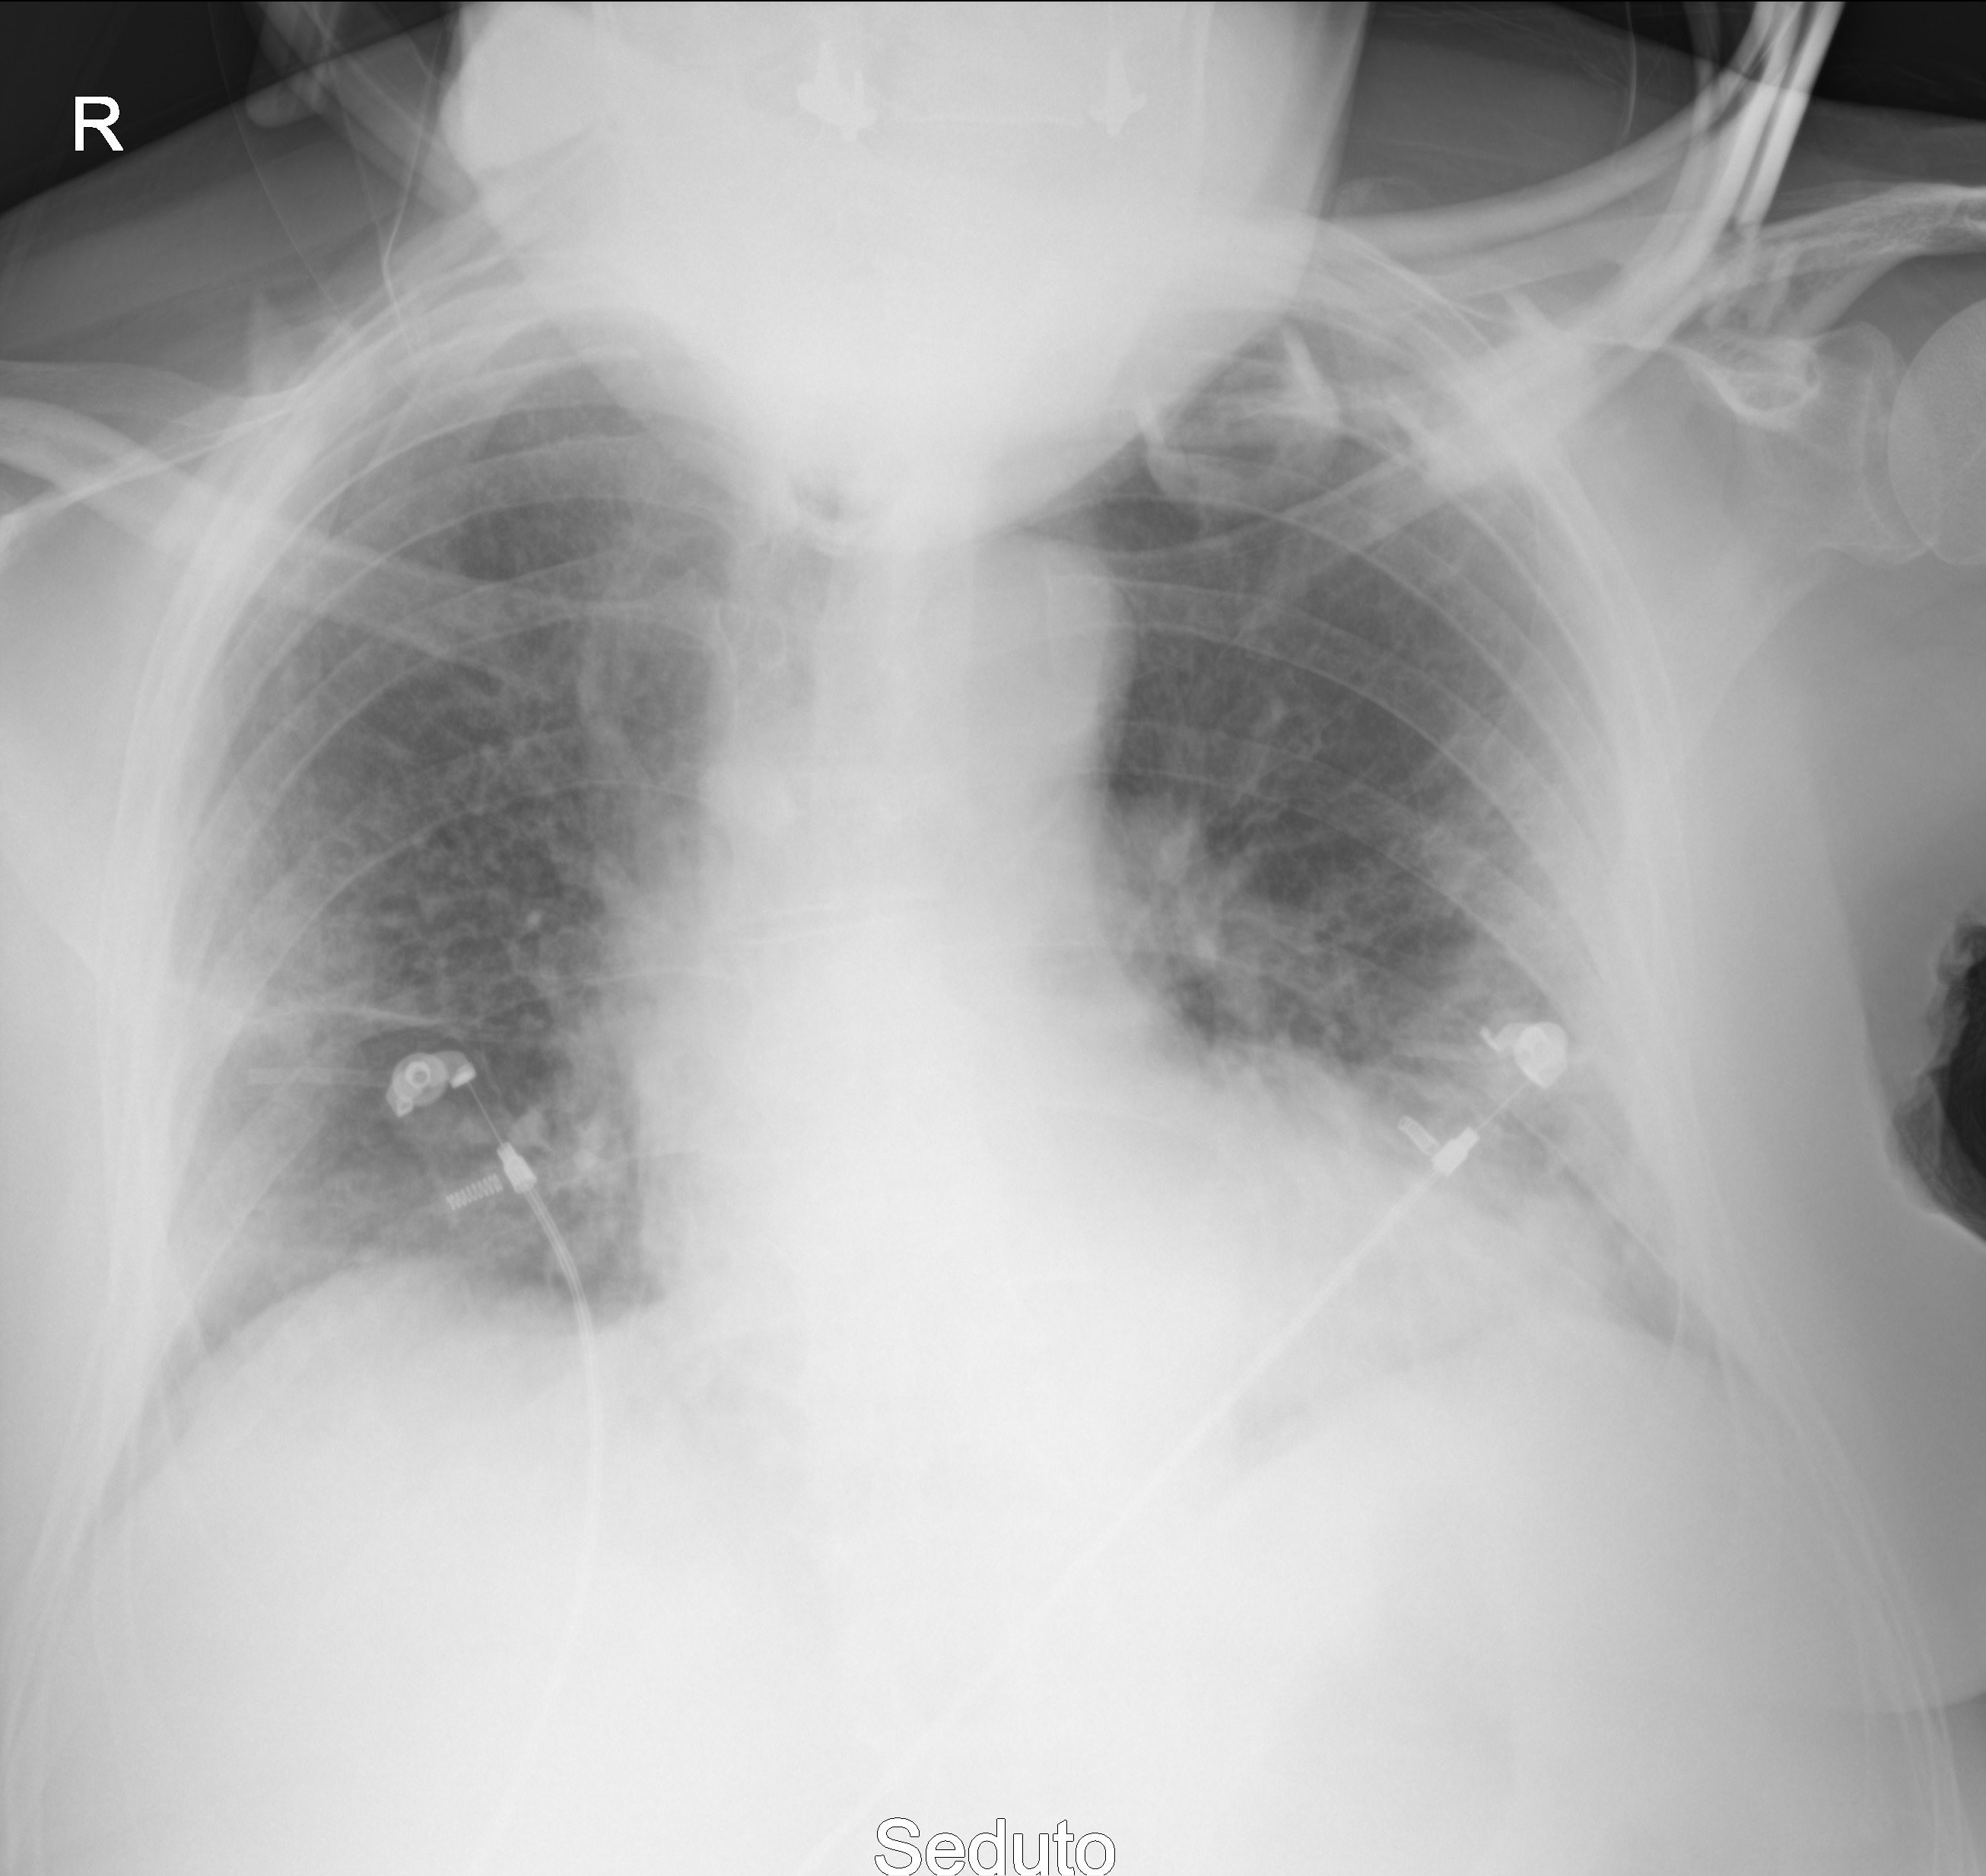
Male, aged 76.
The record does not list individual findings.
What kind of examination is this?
Examination: chest radiograph, single AP view.
The patient tested positive for COVID-19 on a nasopharyngeal swab.